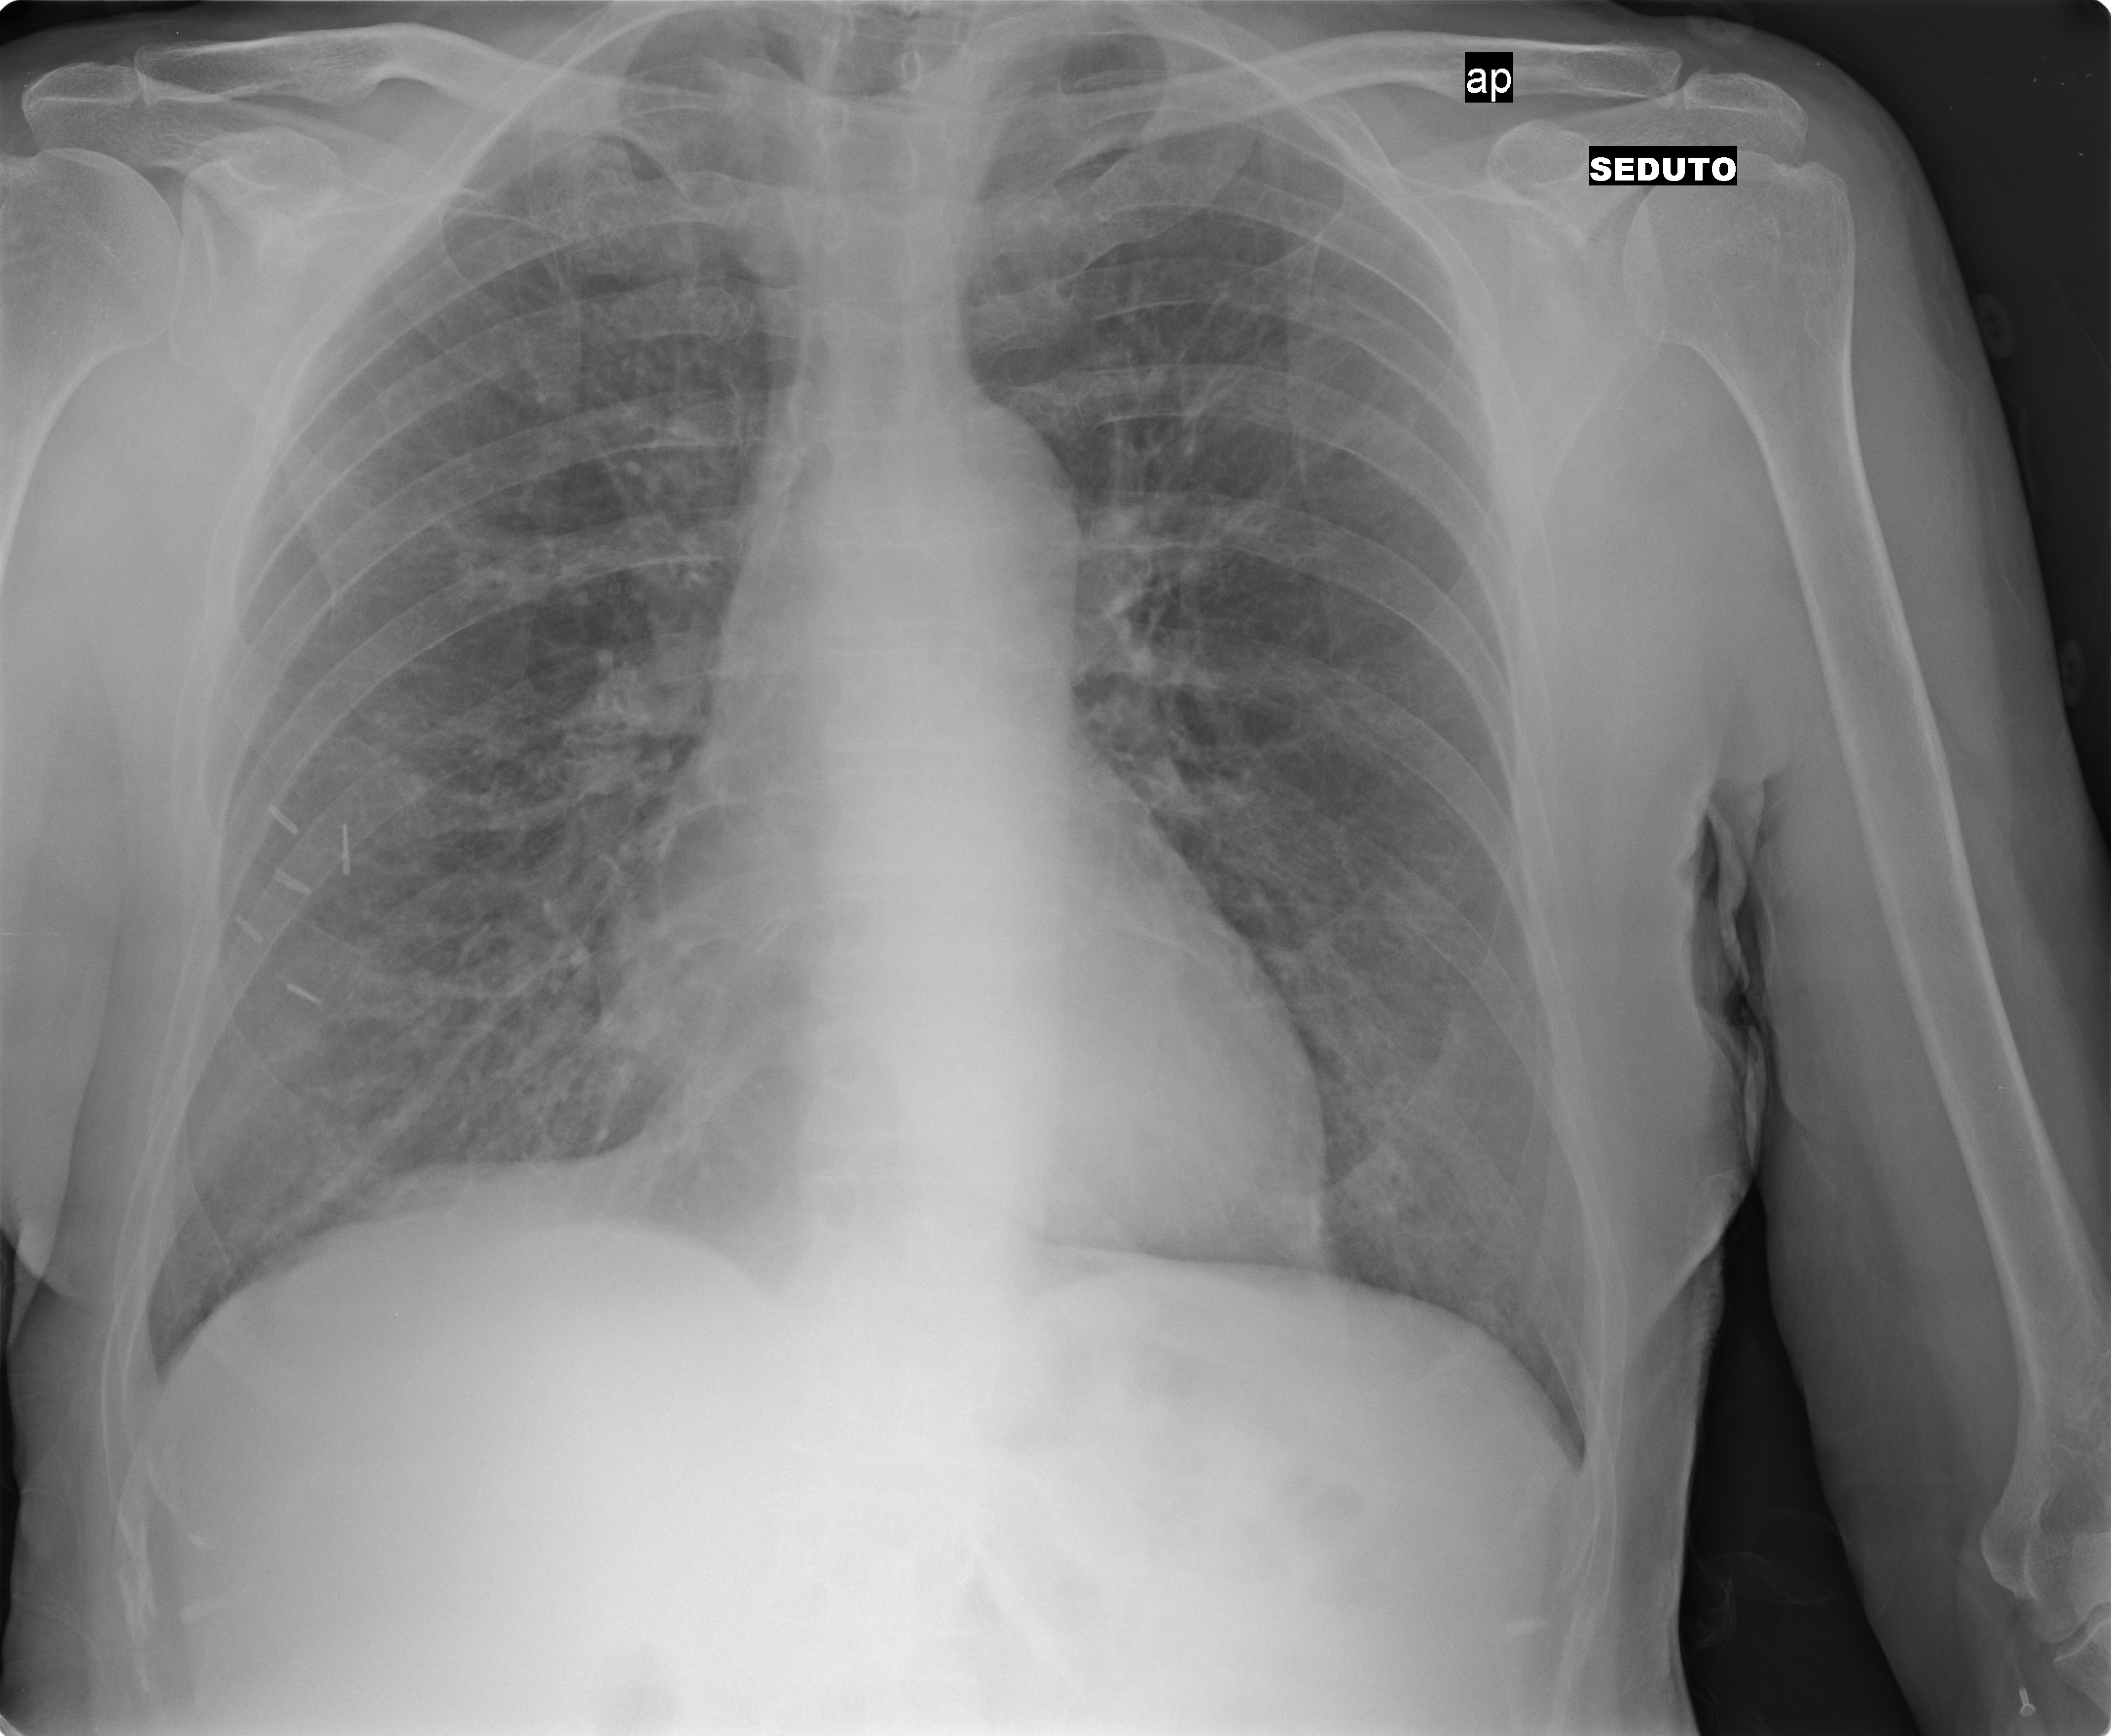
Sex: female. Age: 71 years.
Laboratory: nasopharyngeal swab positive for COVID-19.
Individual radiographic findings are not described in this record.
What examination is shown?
Examination: chest radiograph.
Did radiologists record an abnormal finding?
Yes. Radiologists recorded an abnormal finding.